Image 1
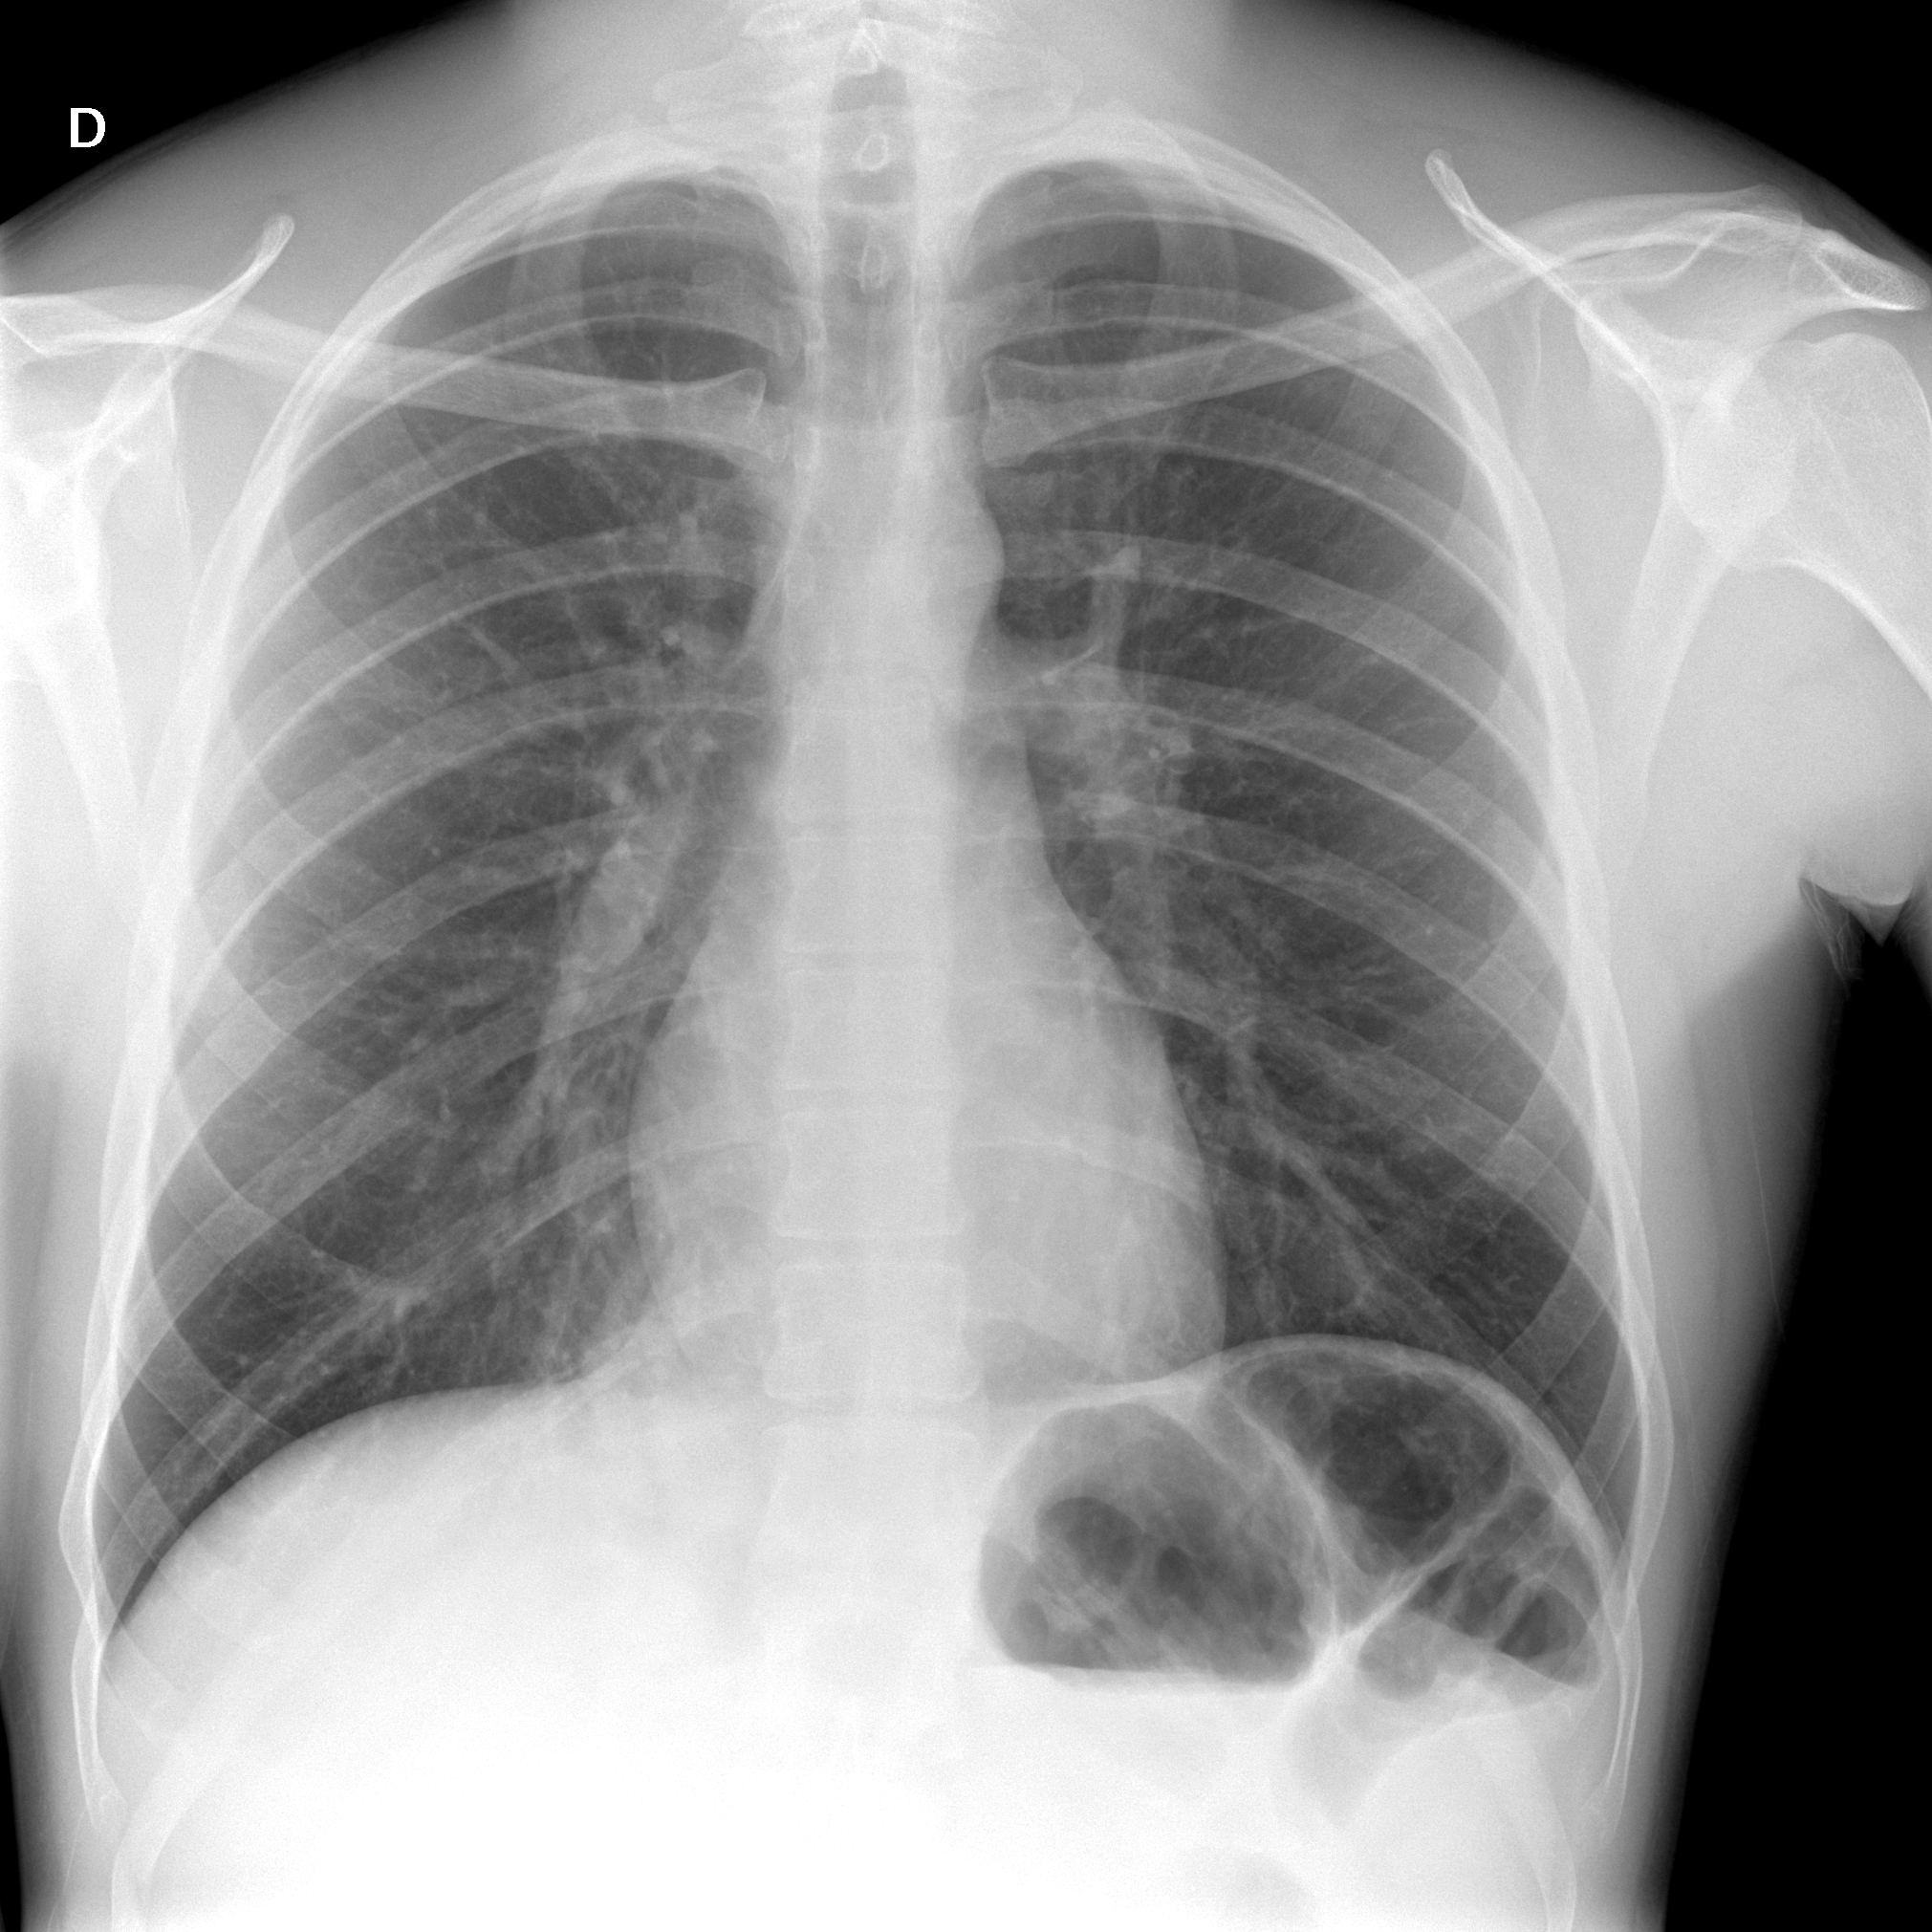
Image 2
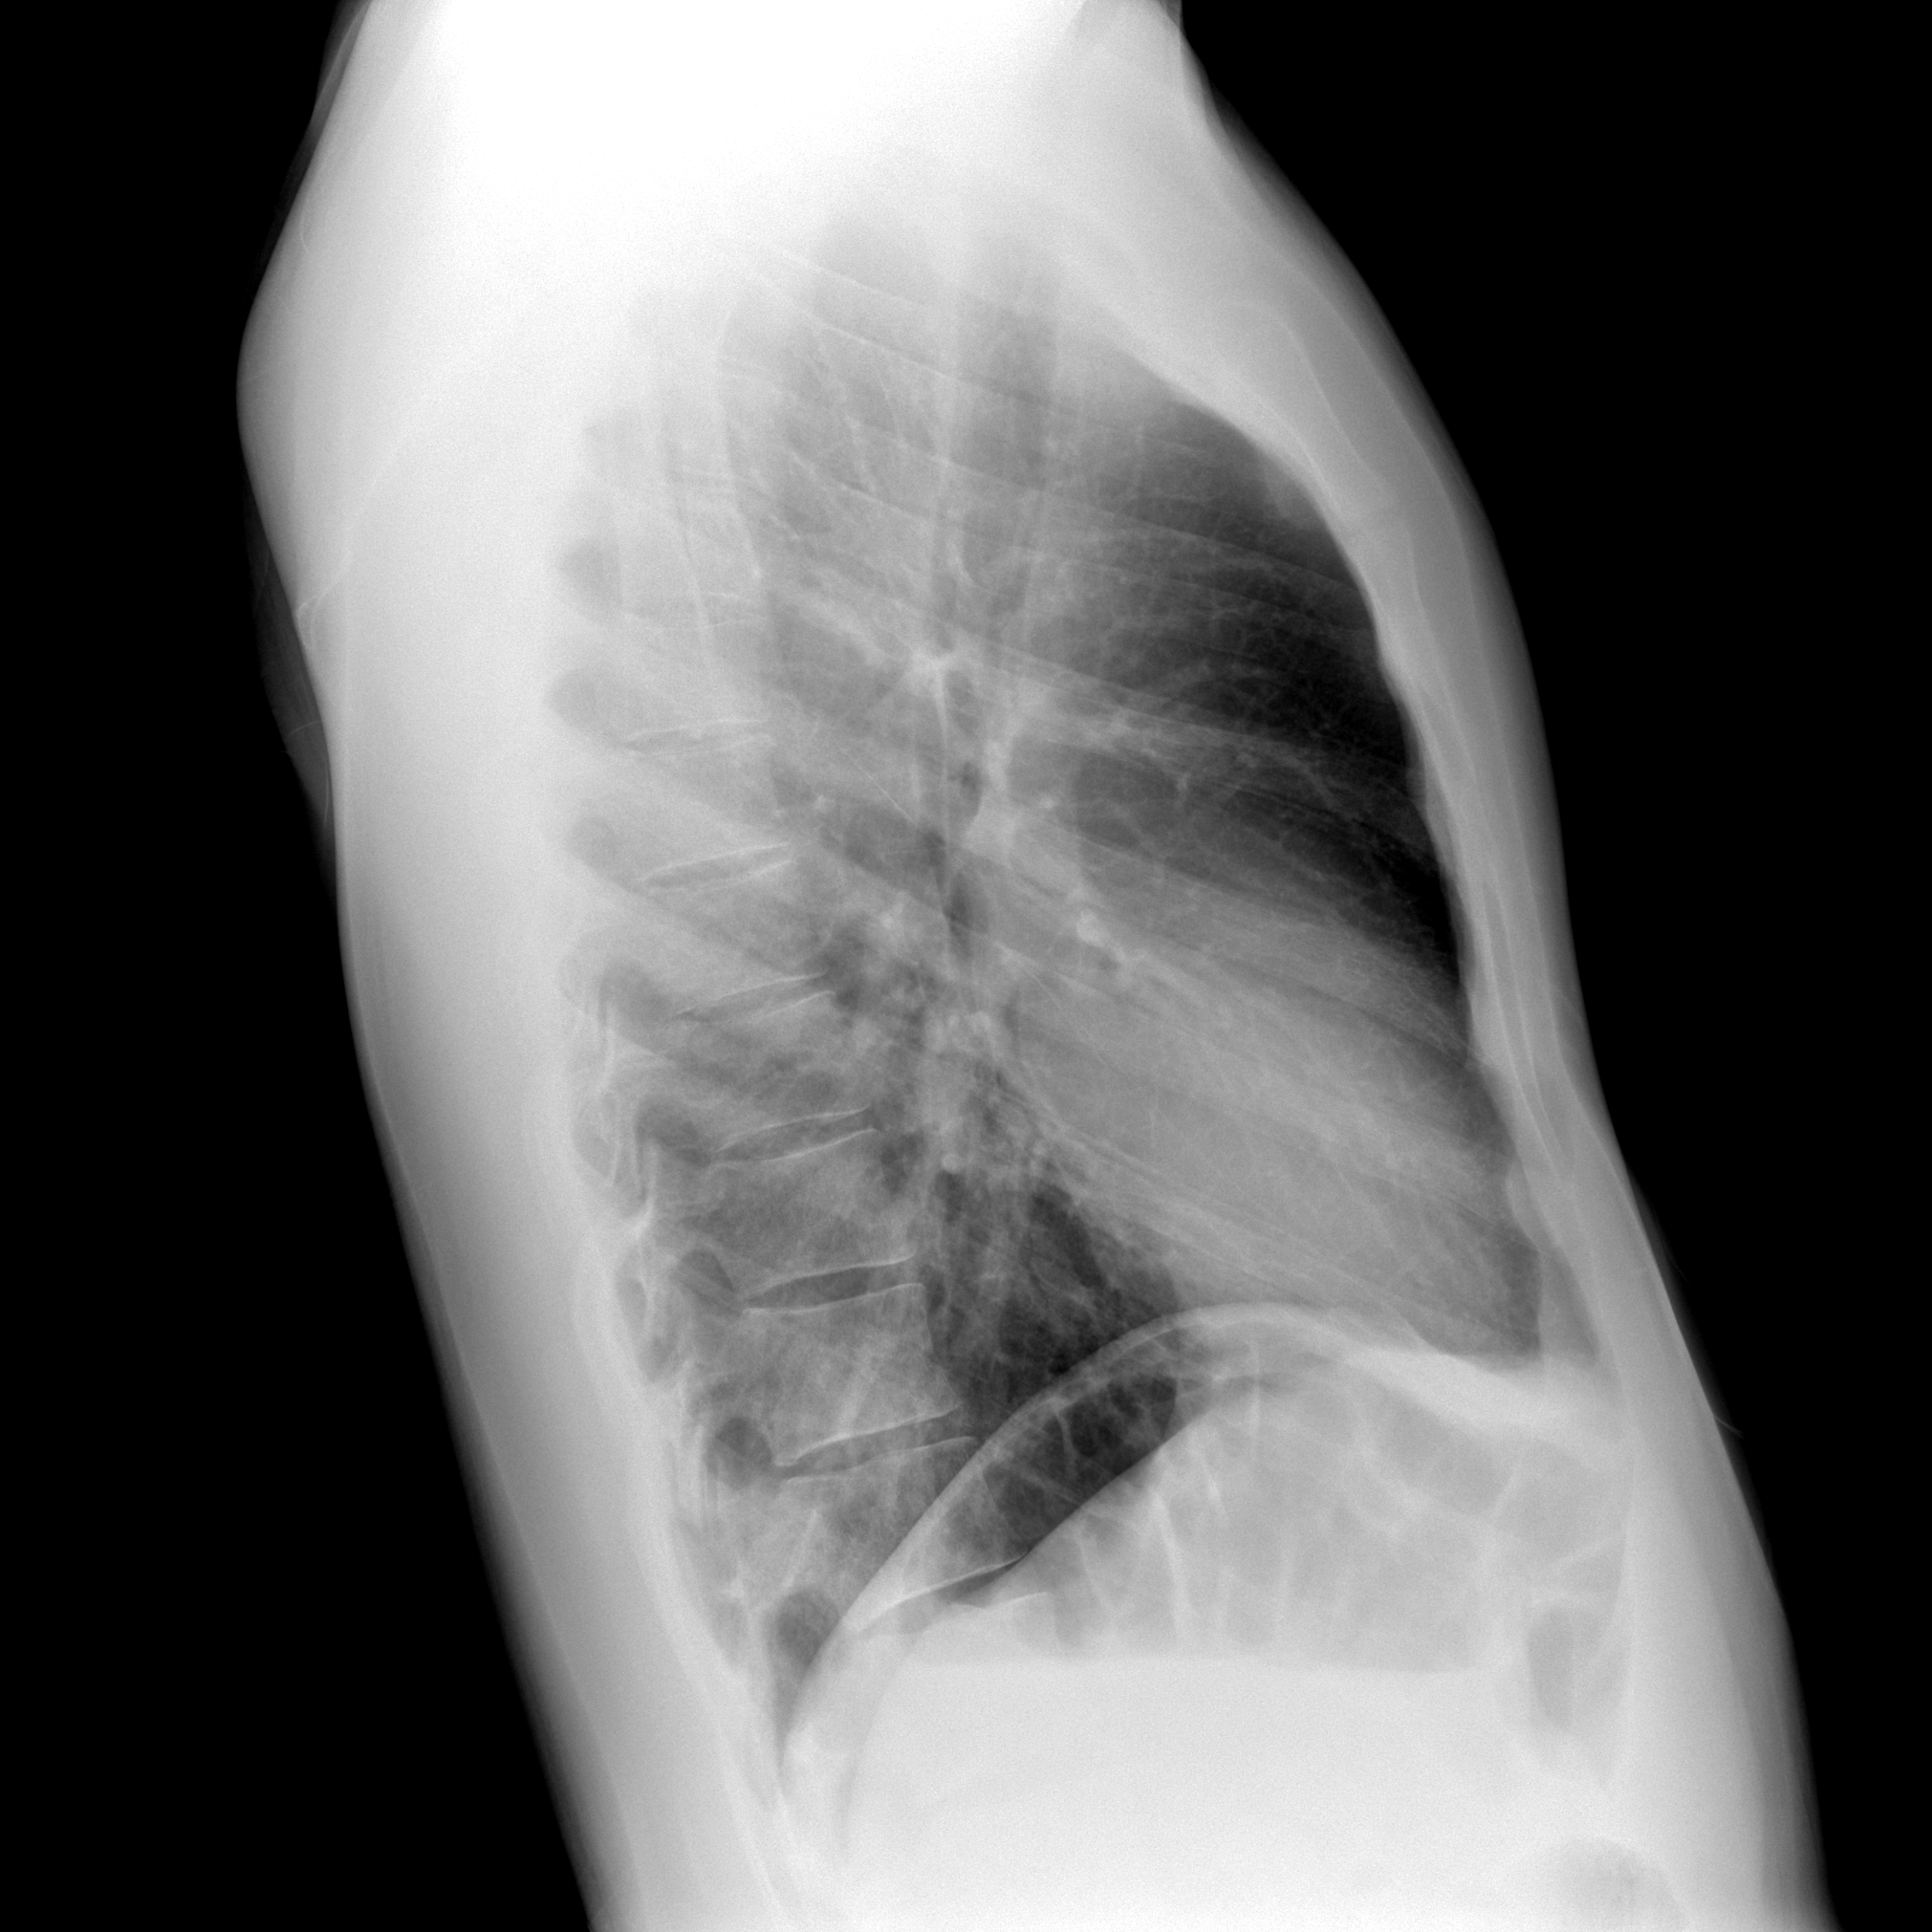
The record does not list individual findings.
Examination: chest radiograph
Projection: PA (Image 1), lateral (Image 2)
COVID-19 swab: negative (virus not detected)
Recorded assessment: no apparent lung abnormality